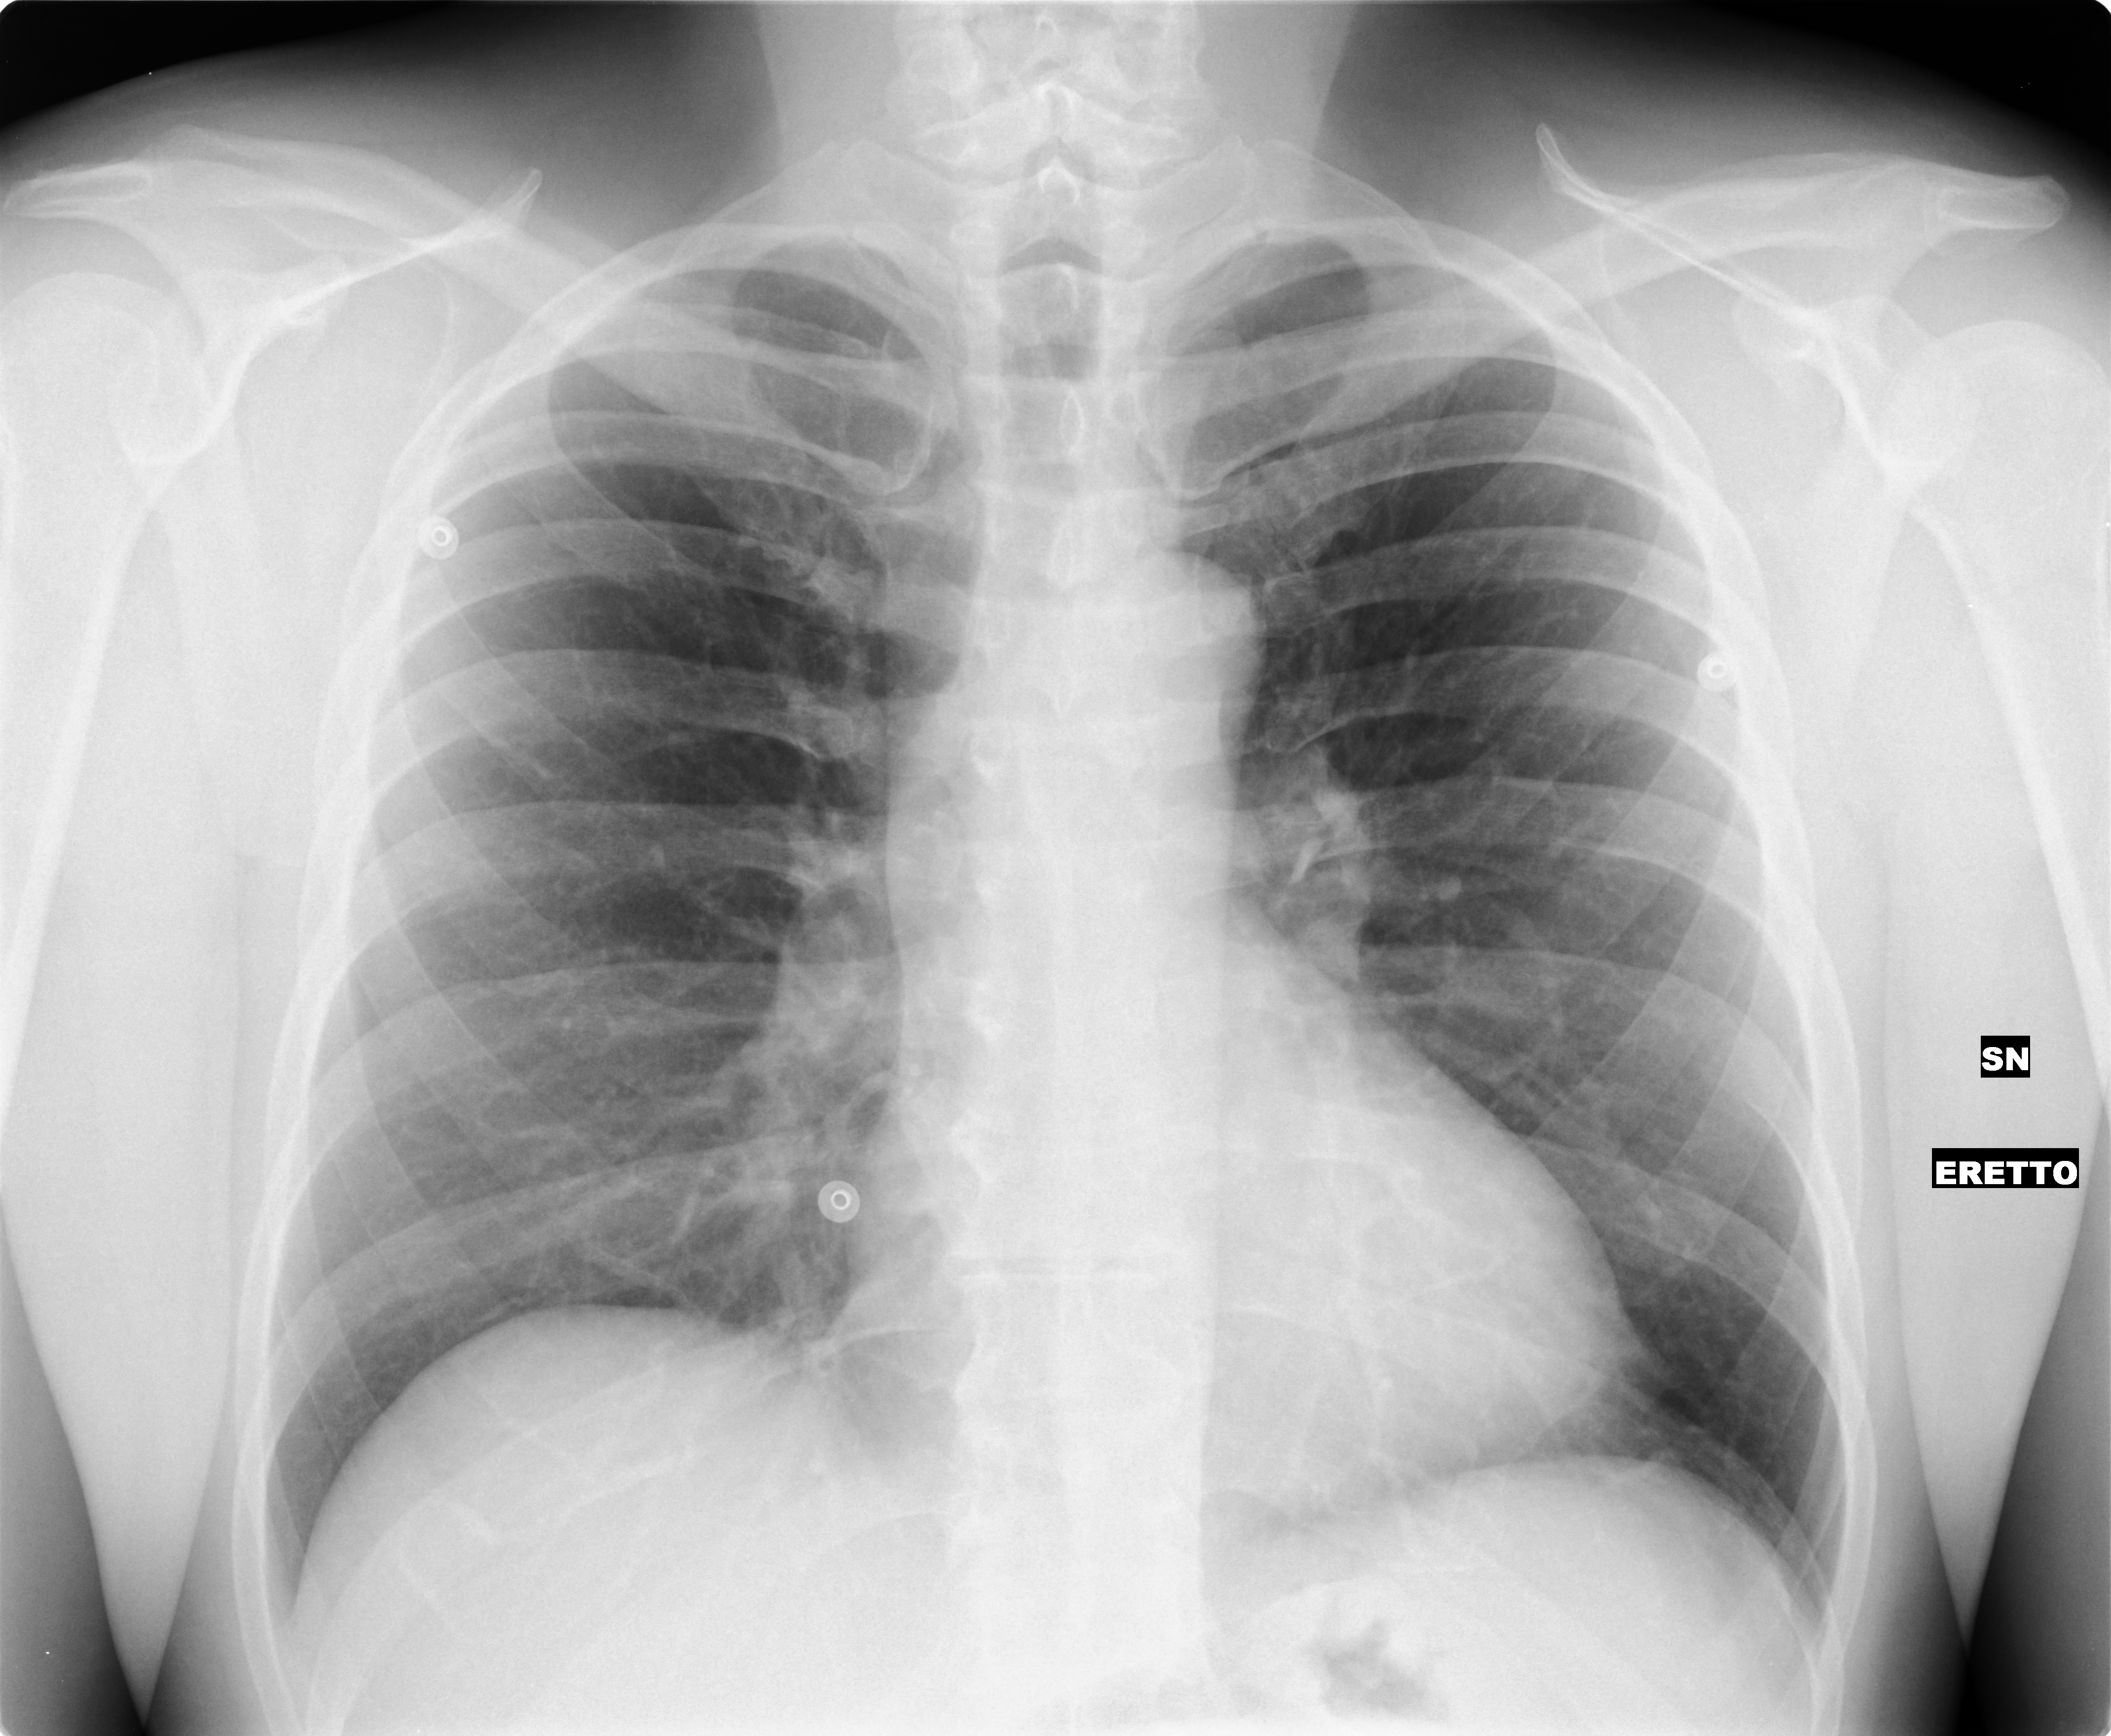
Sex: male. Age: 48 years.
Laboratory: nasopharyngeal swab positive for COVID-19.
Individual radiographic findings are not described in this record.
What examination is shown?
Examination: chest radiograph.
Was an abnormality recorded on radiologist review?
No. The radiologists saw no apparent lung abnormality.